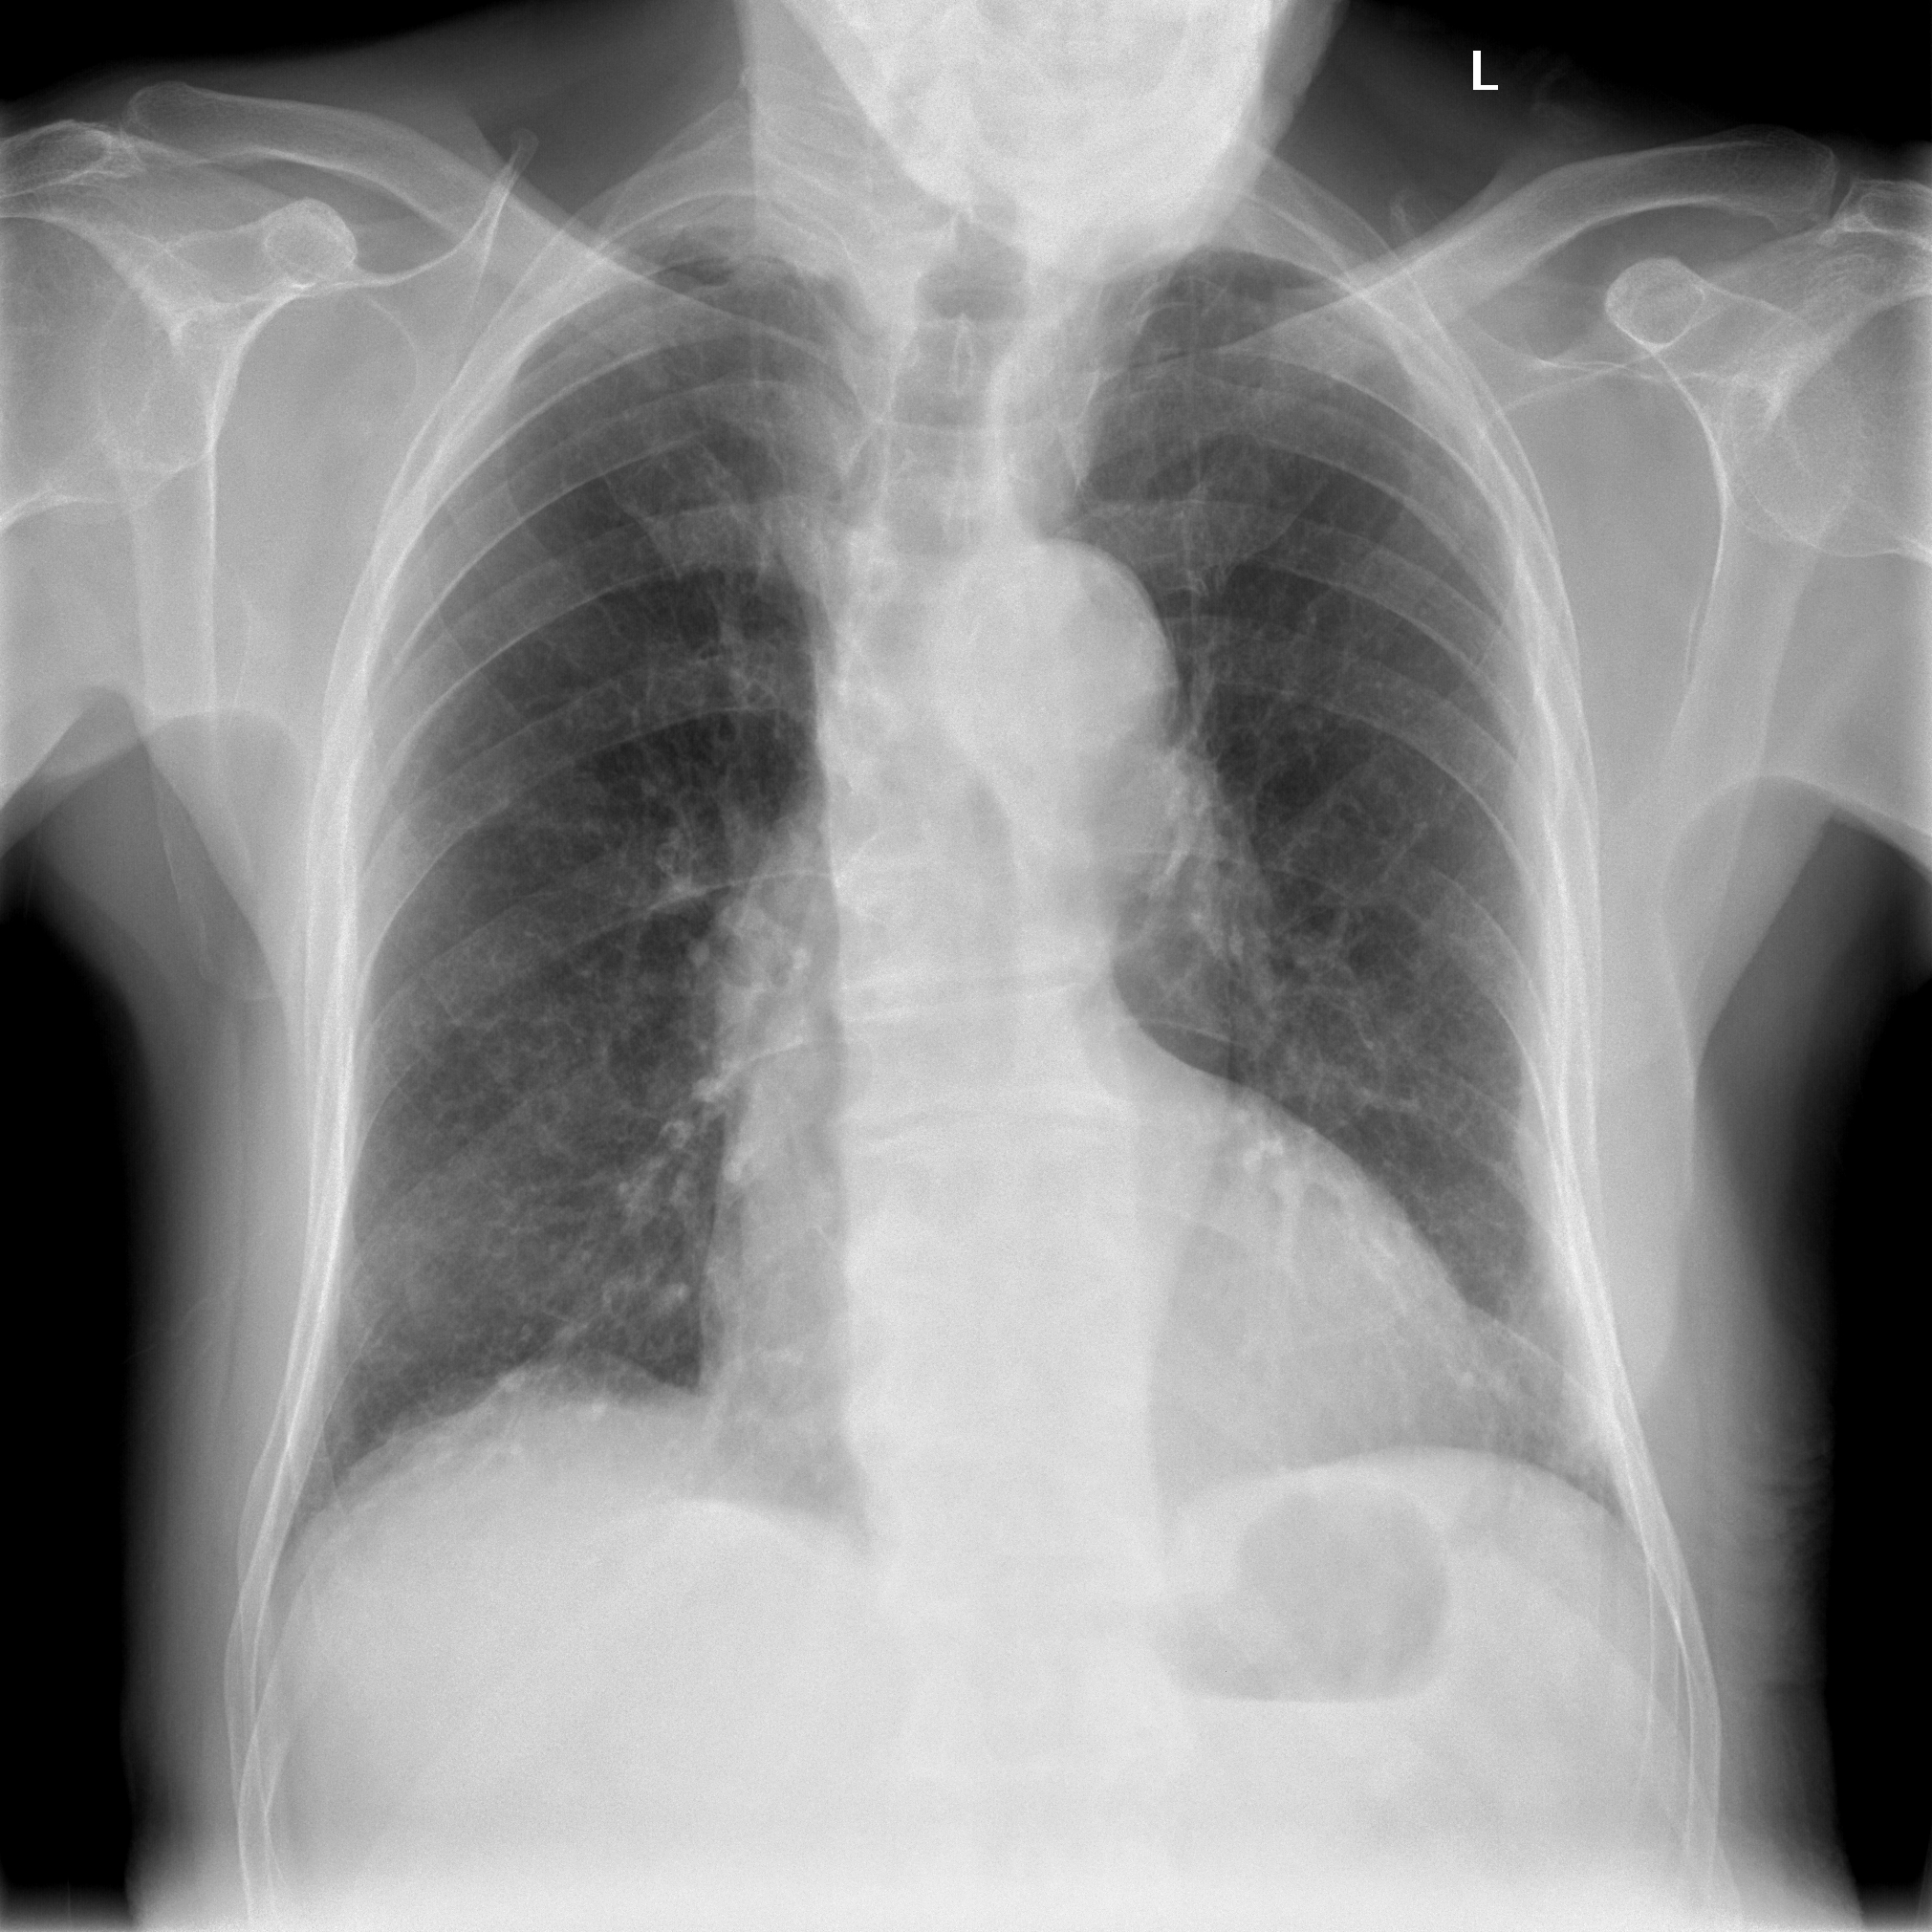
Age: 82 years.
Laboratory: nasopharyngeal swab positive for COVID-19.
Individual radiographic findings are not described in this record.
Examination: chest X-ray
Projection: PA (posteroanterior)
Sex: male
Recorded assessment: radiological finding recorded